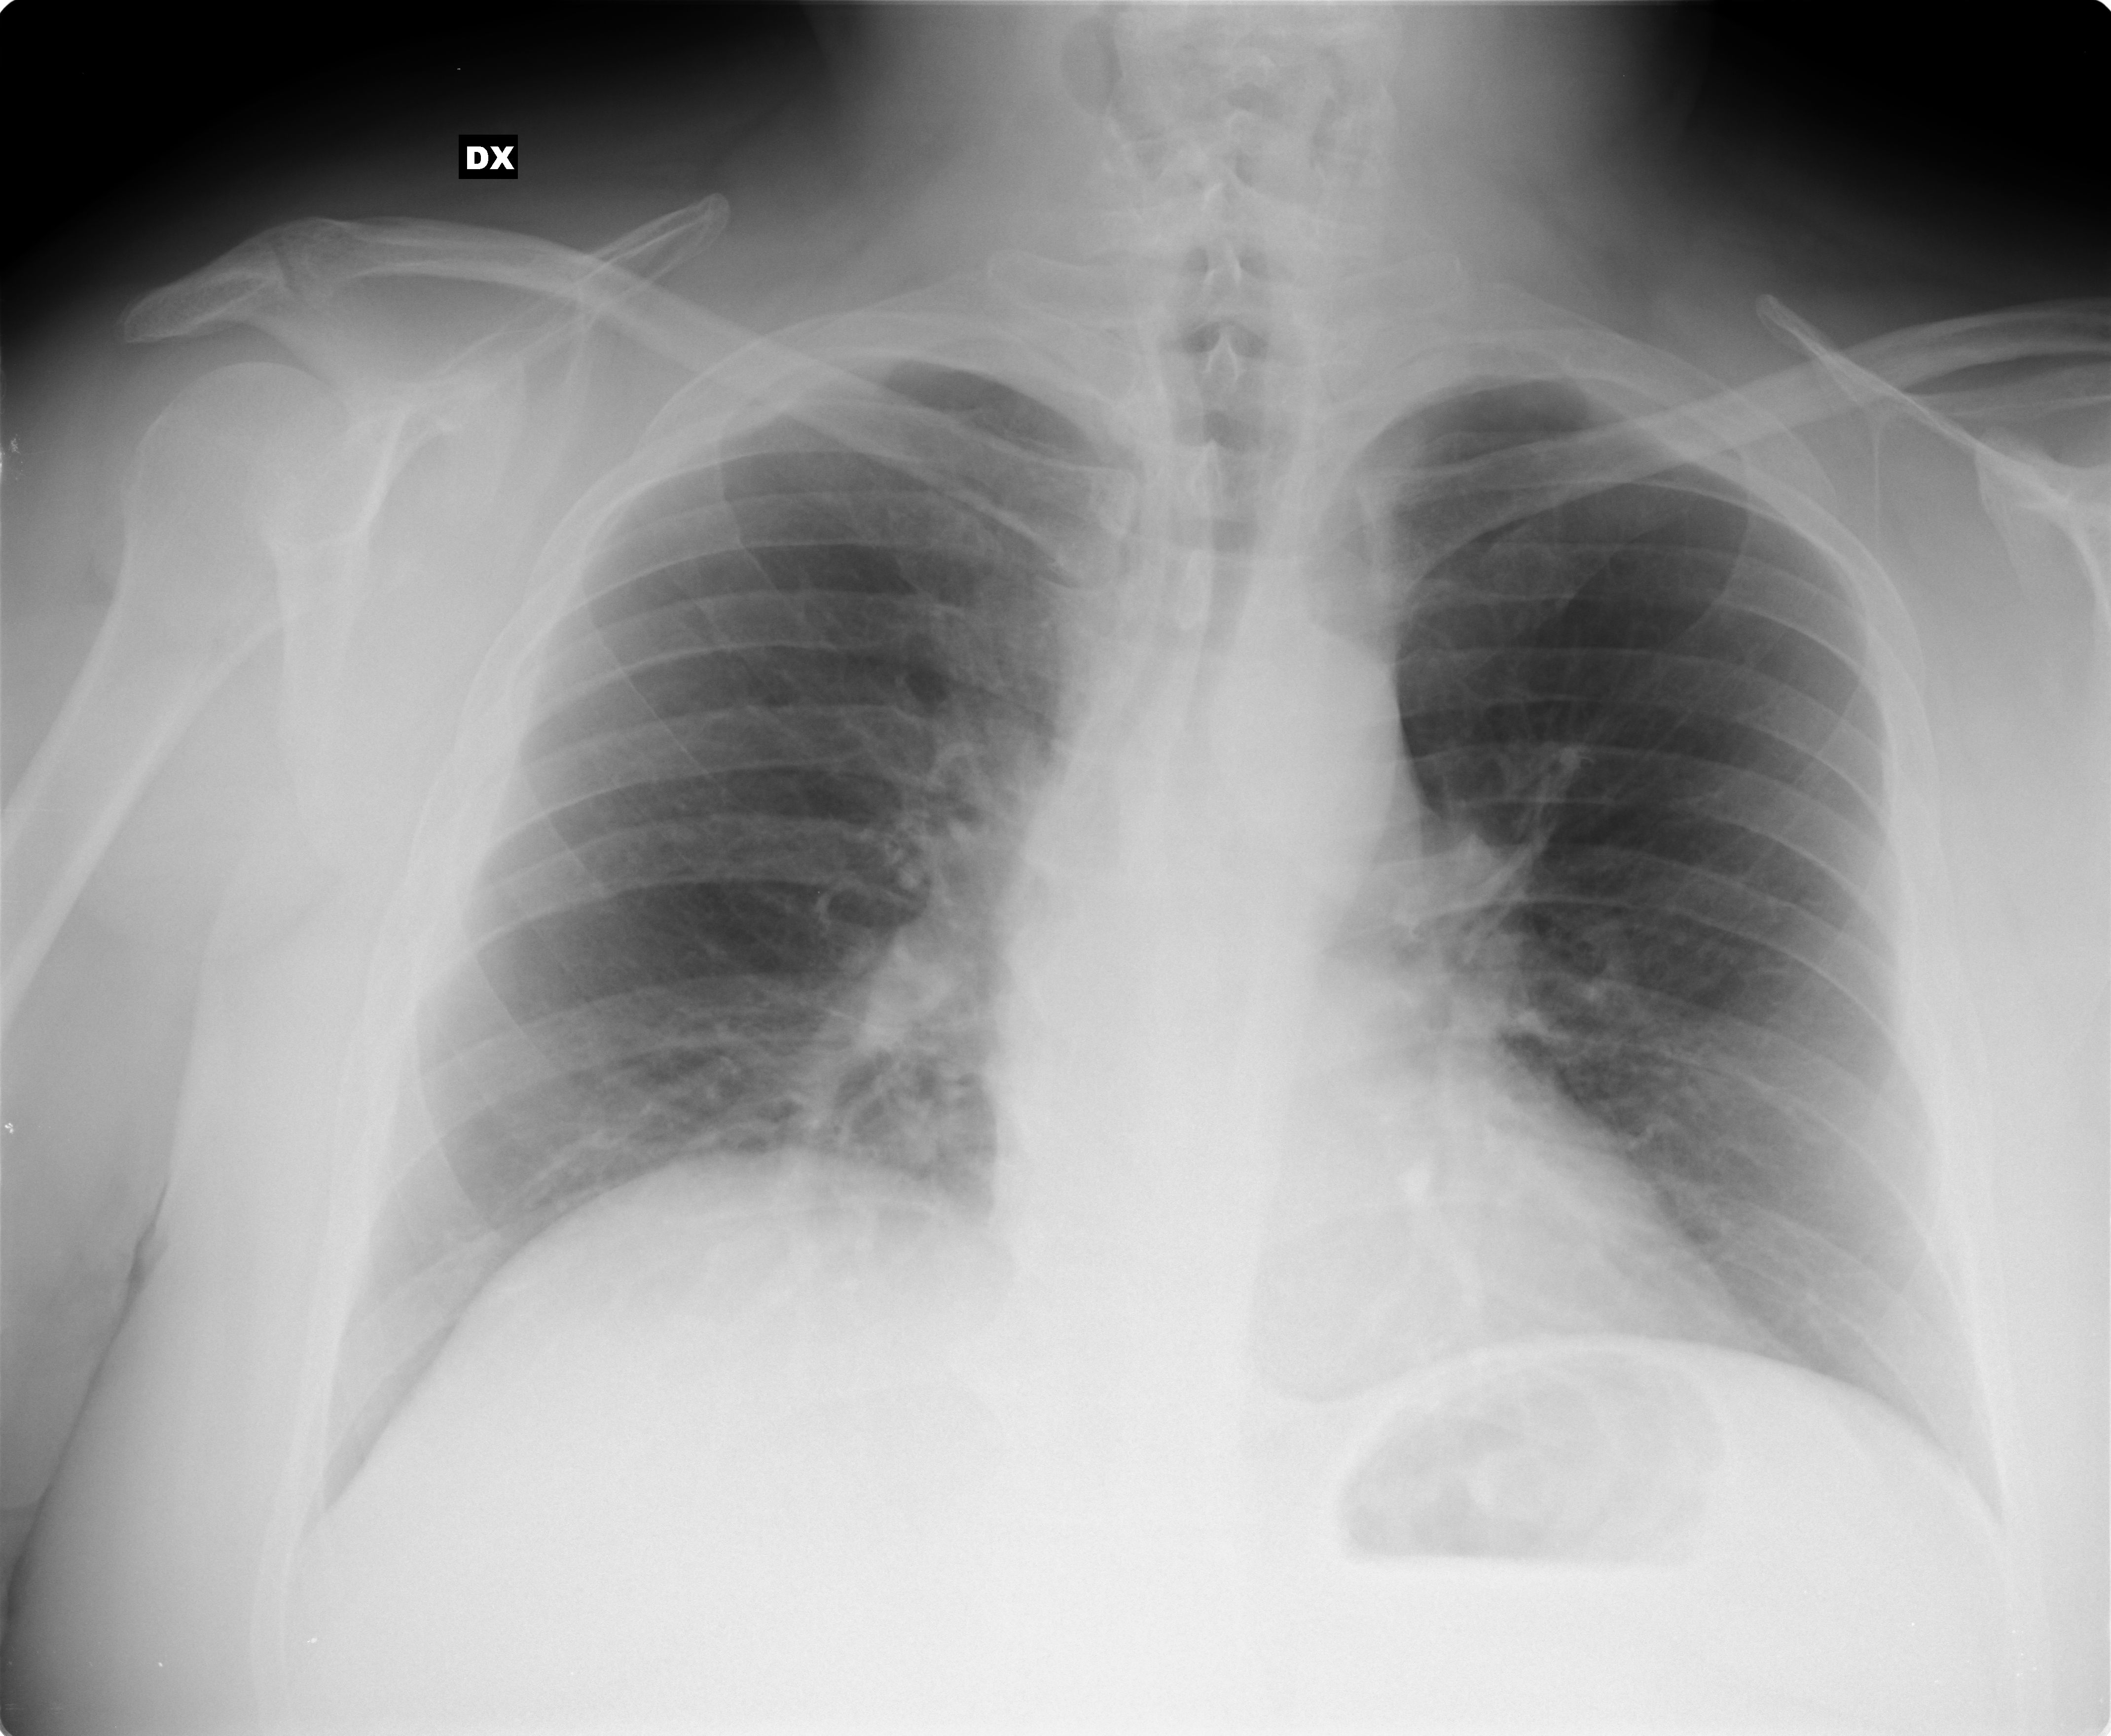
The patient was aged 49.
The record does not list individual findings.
Examination: CXR
Sex: male
COVID-19 swab: negative (virus not detected)
Radiologist review: no apparent lung pathology